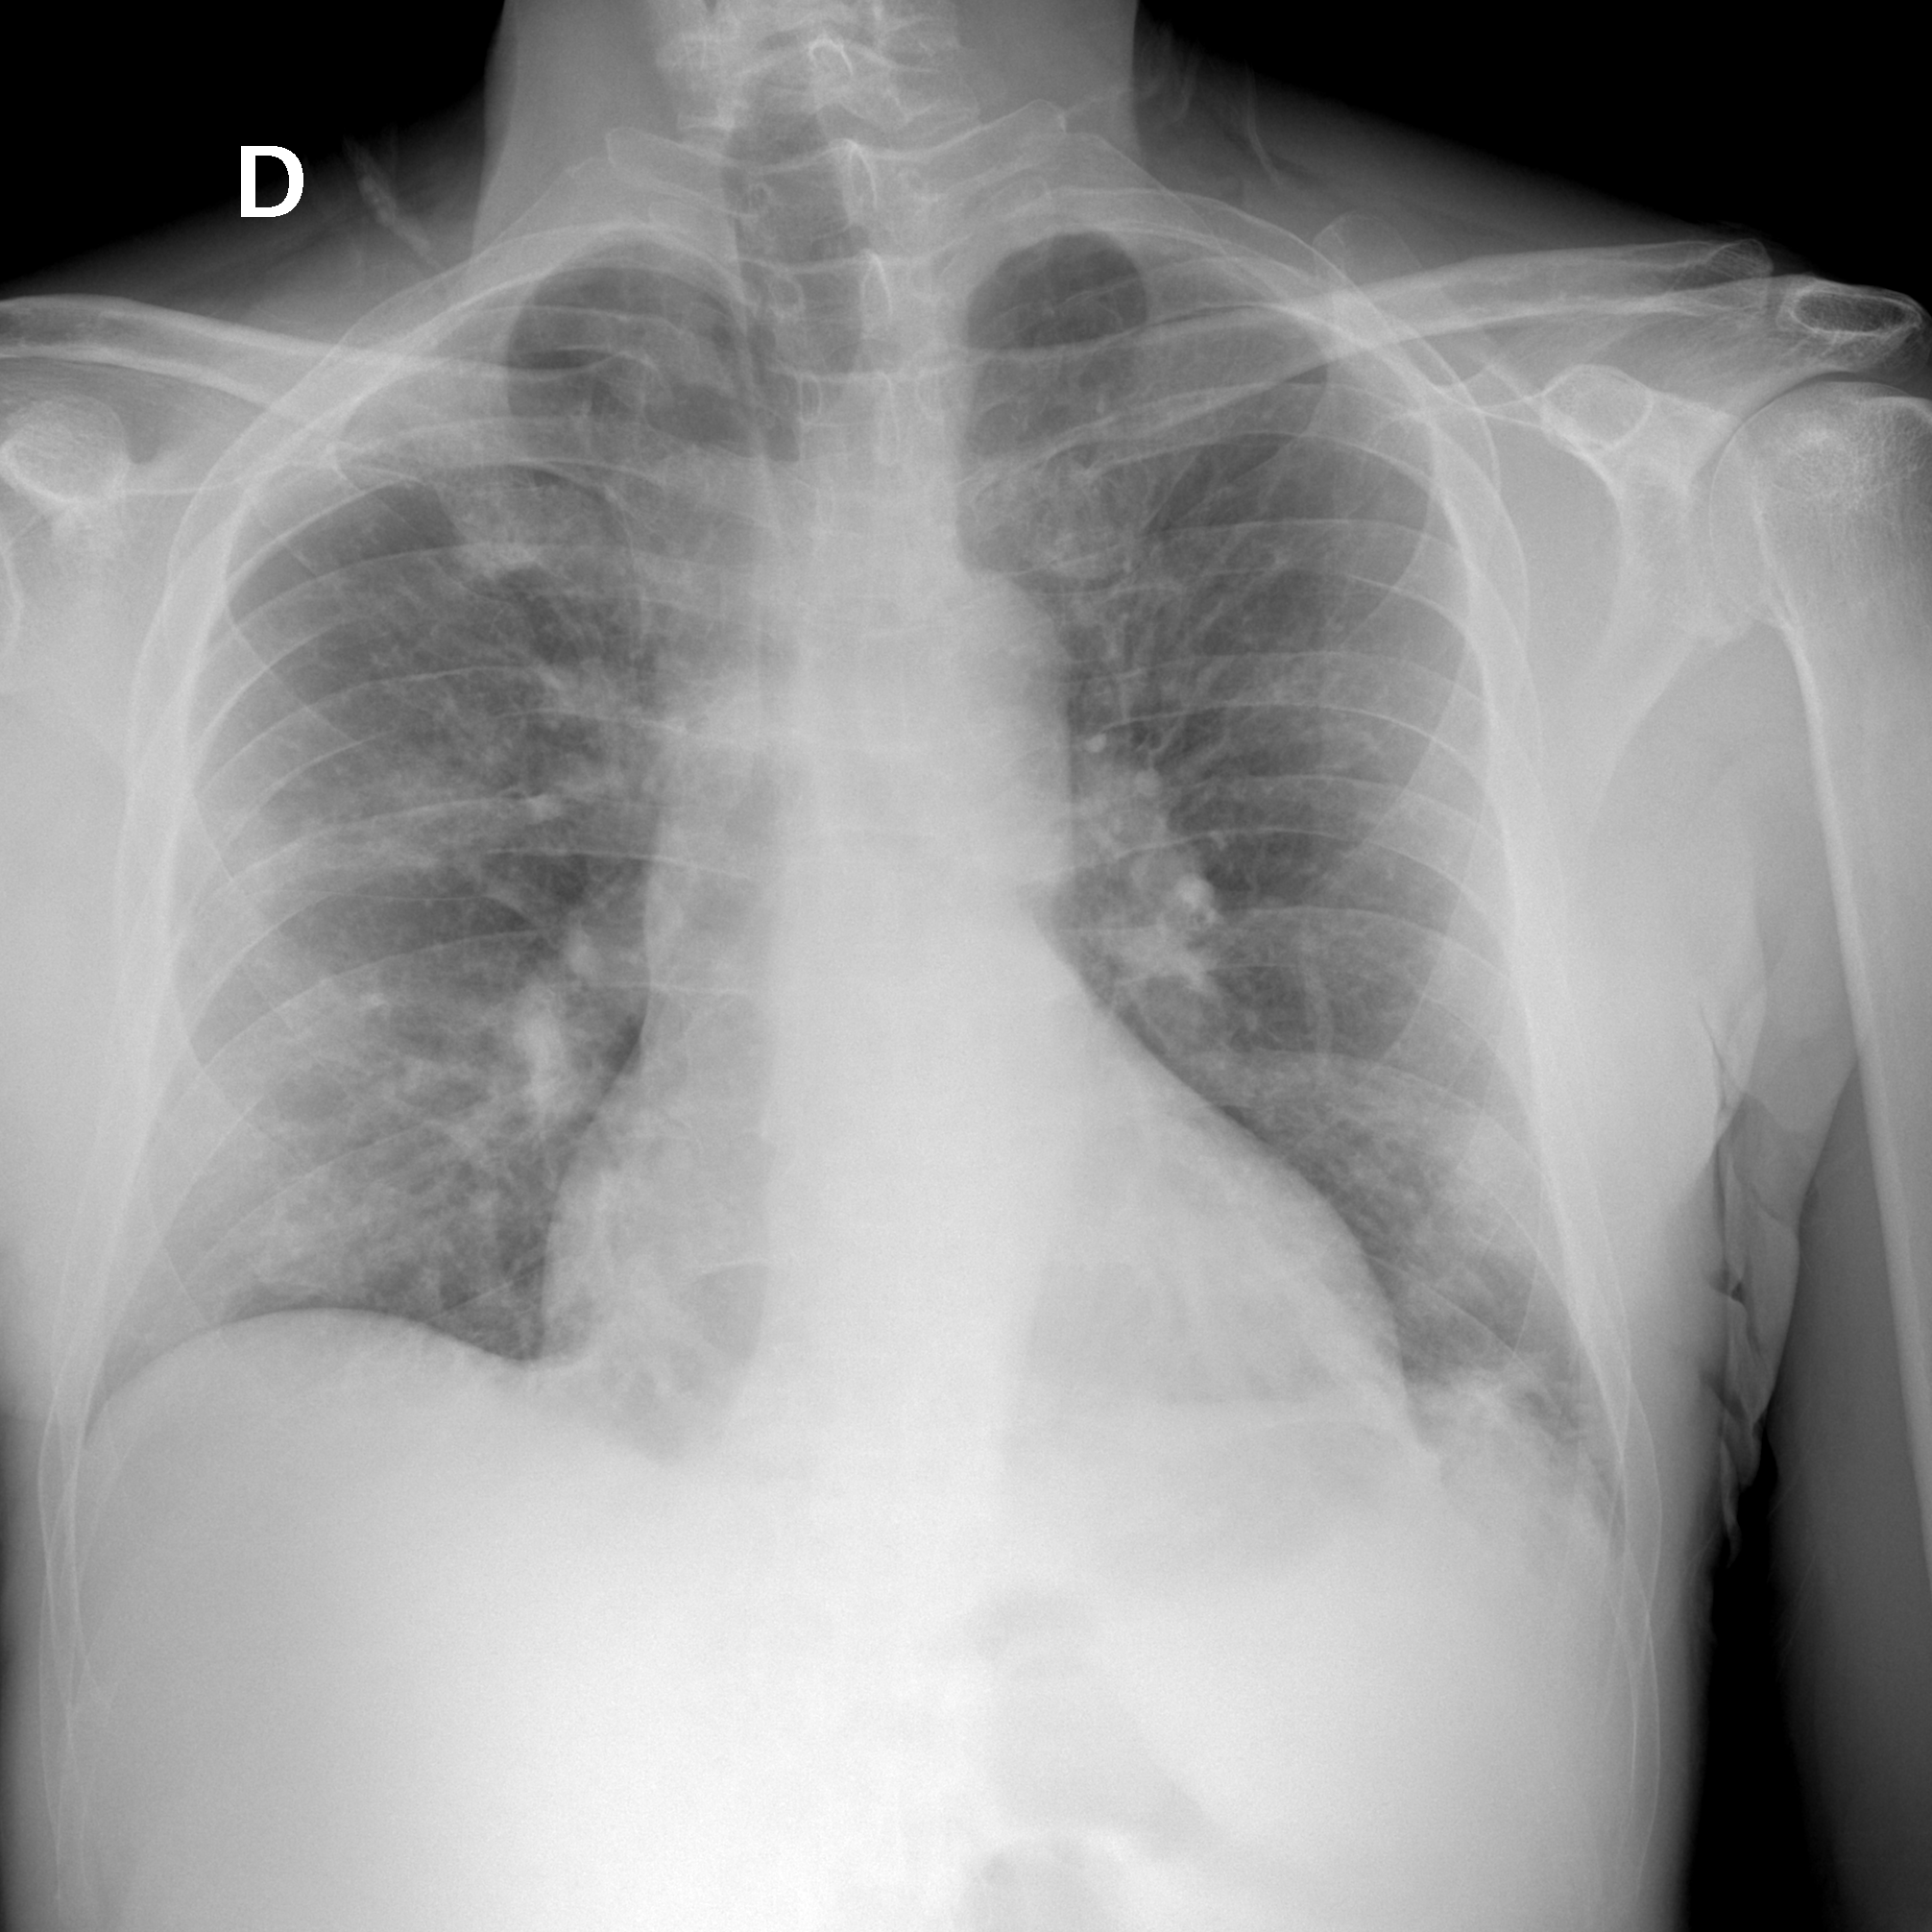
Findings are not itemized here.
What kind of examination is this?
Chest X-ray, anteroposterior (AP) projection.
The patient's COVID-19 swab test came back positive.